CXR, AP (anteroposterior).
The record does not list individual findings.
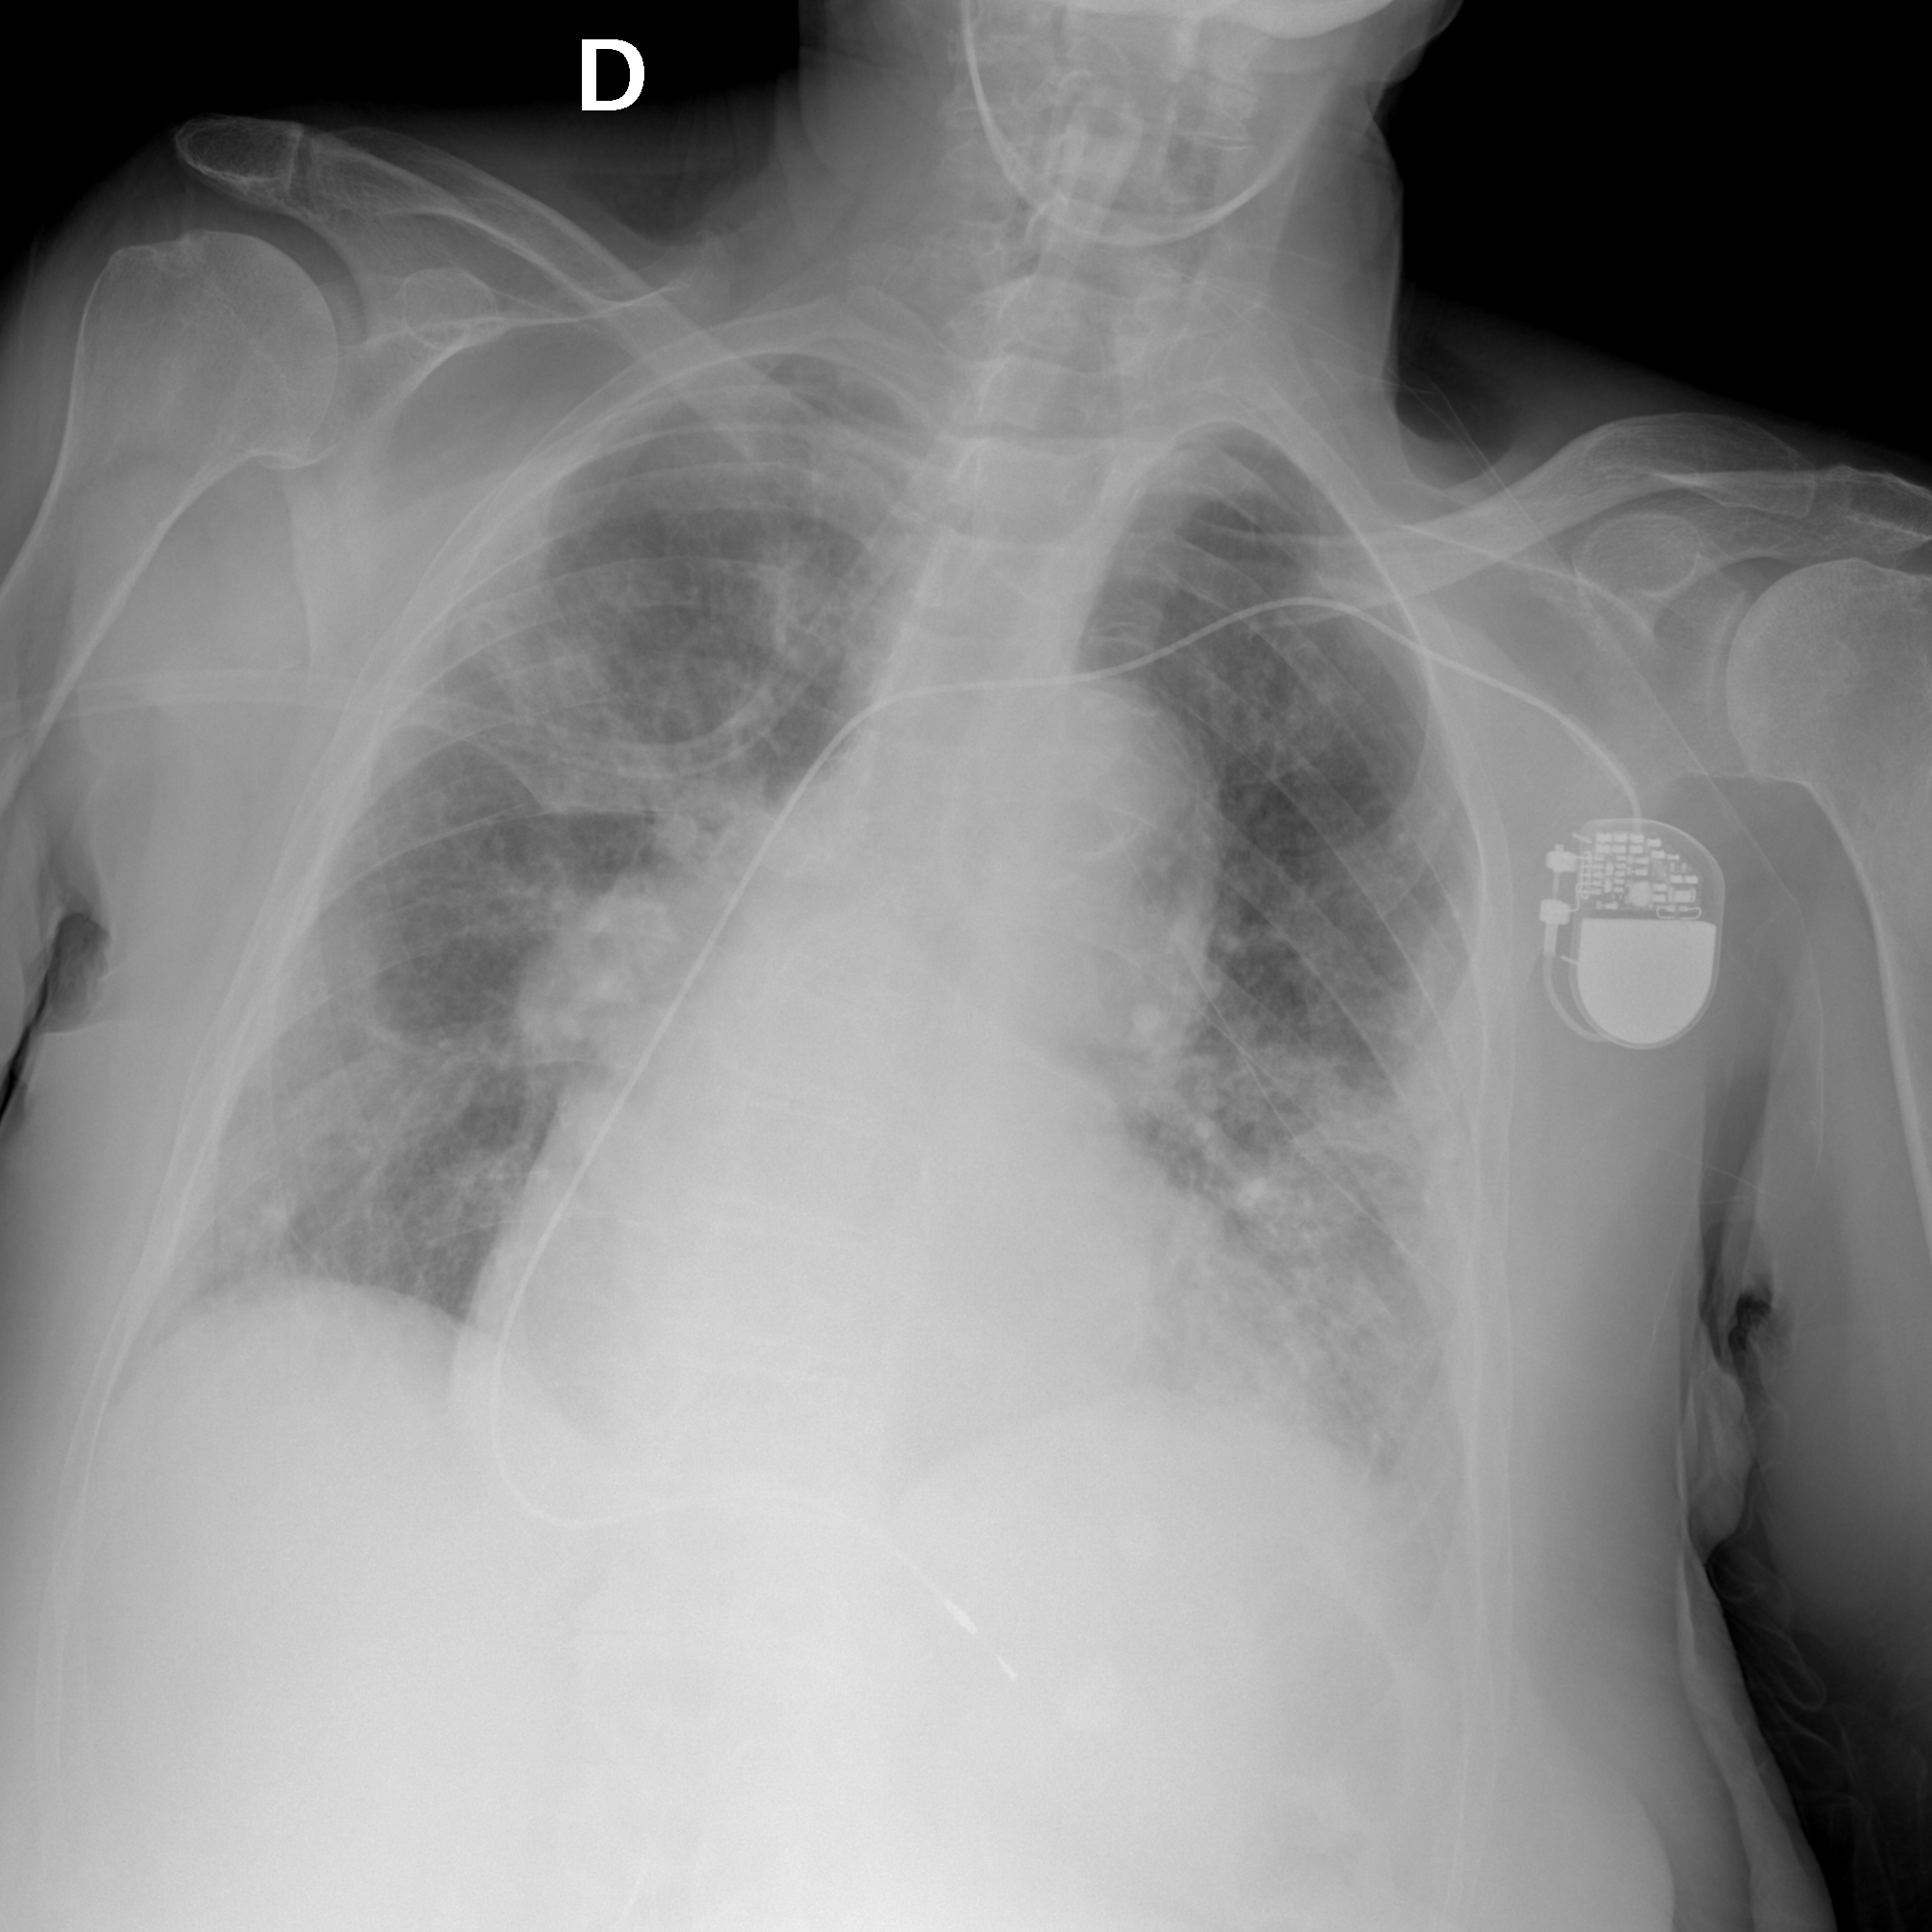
SARS-CoV-2 swab result: positive